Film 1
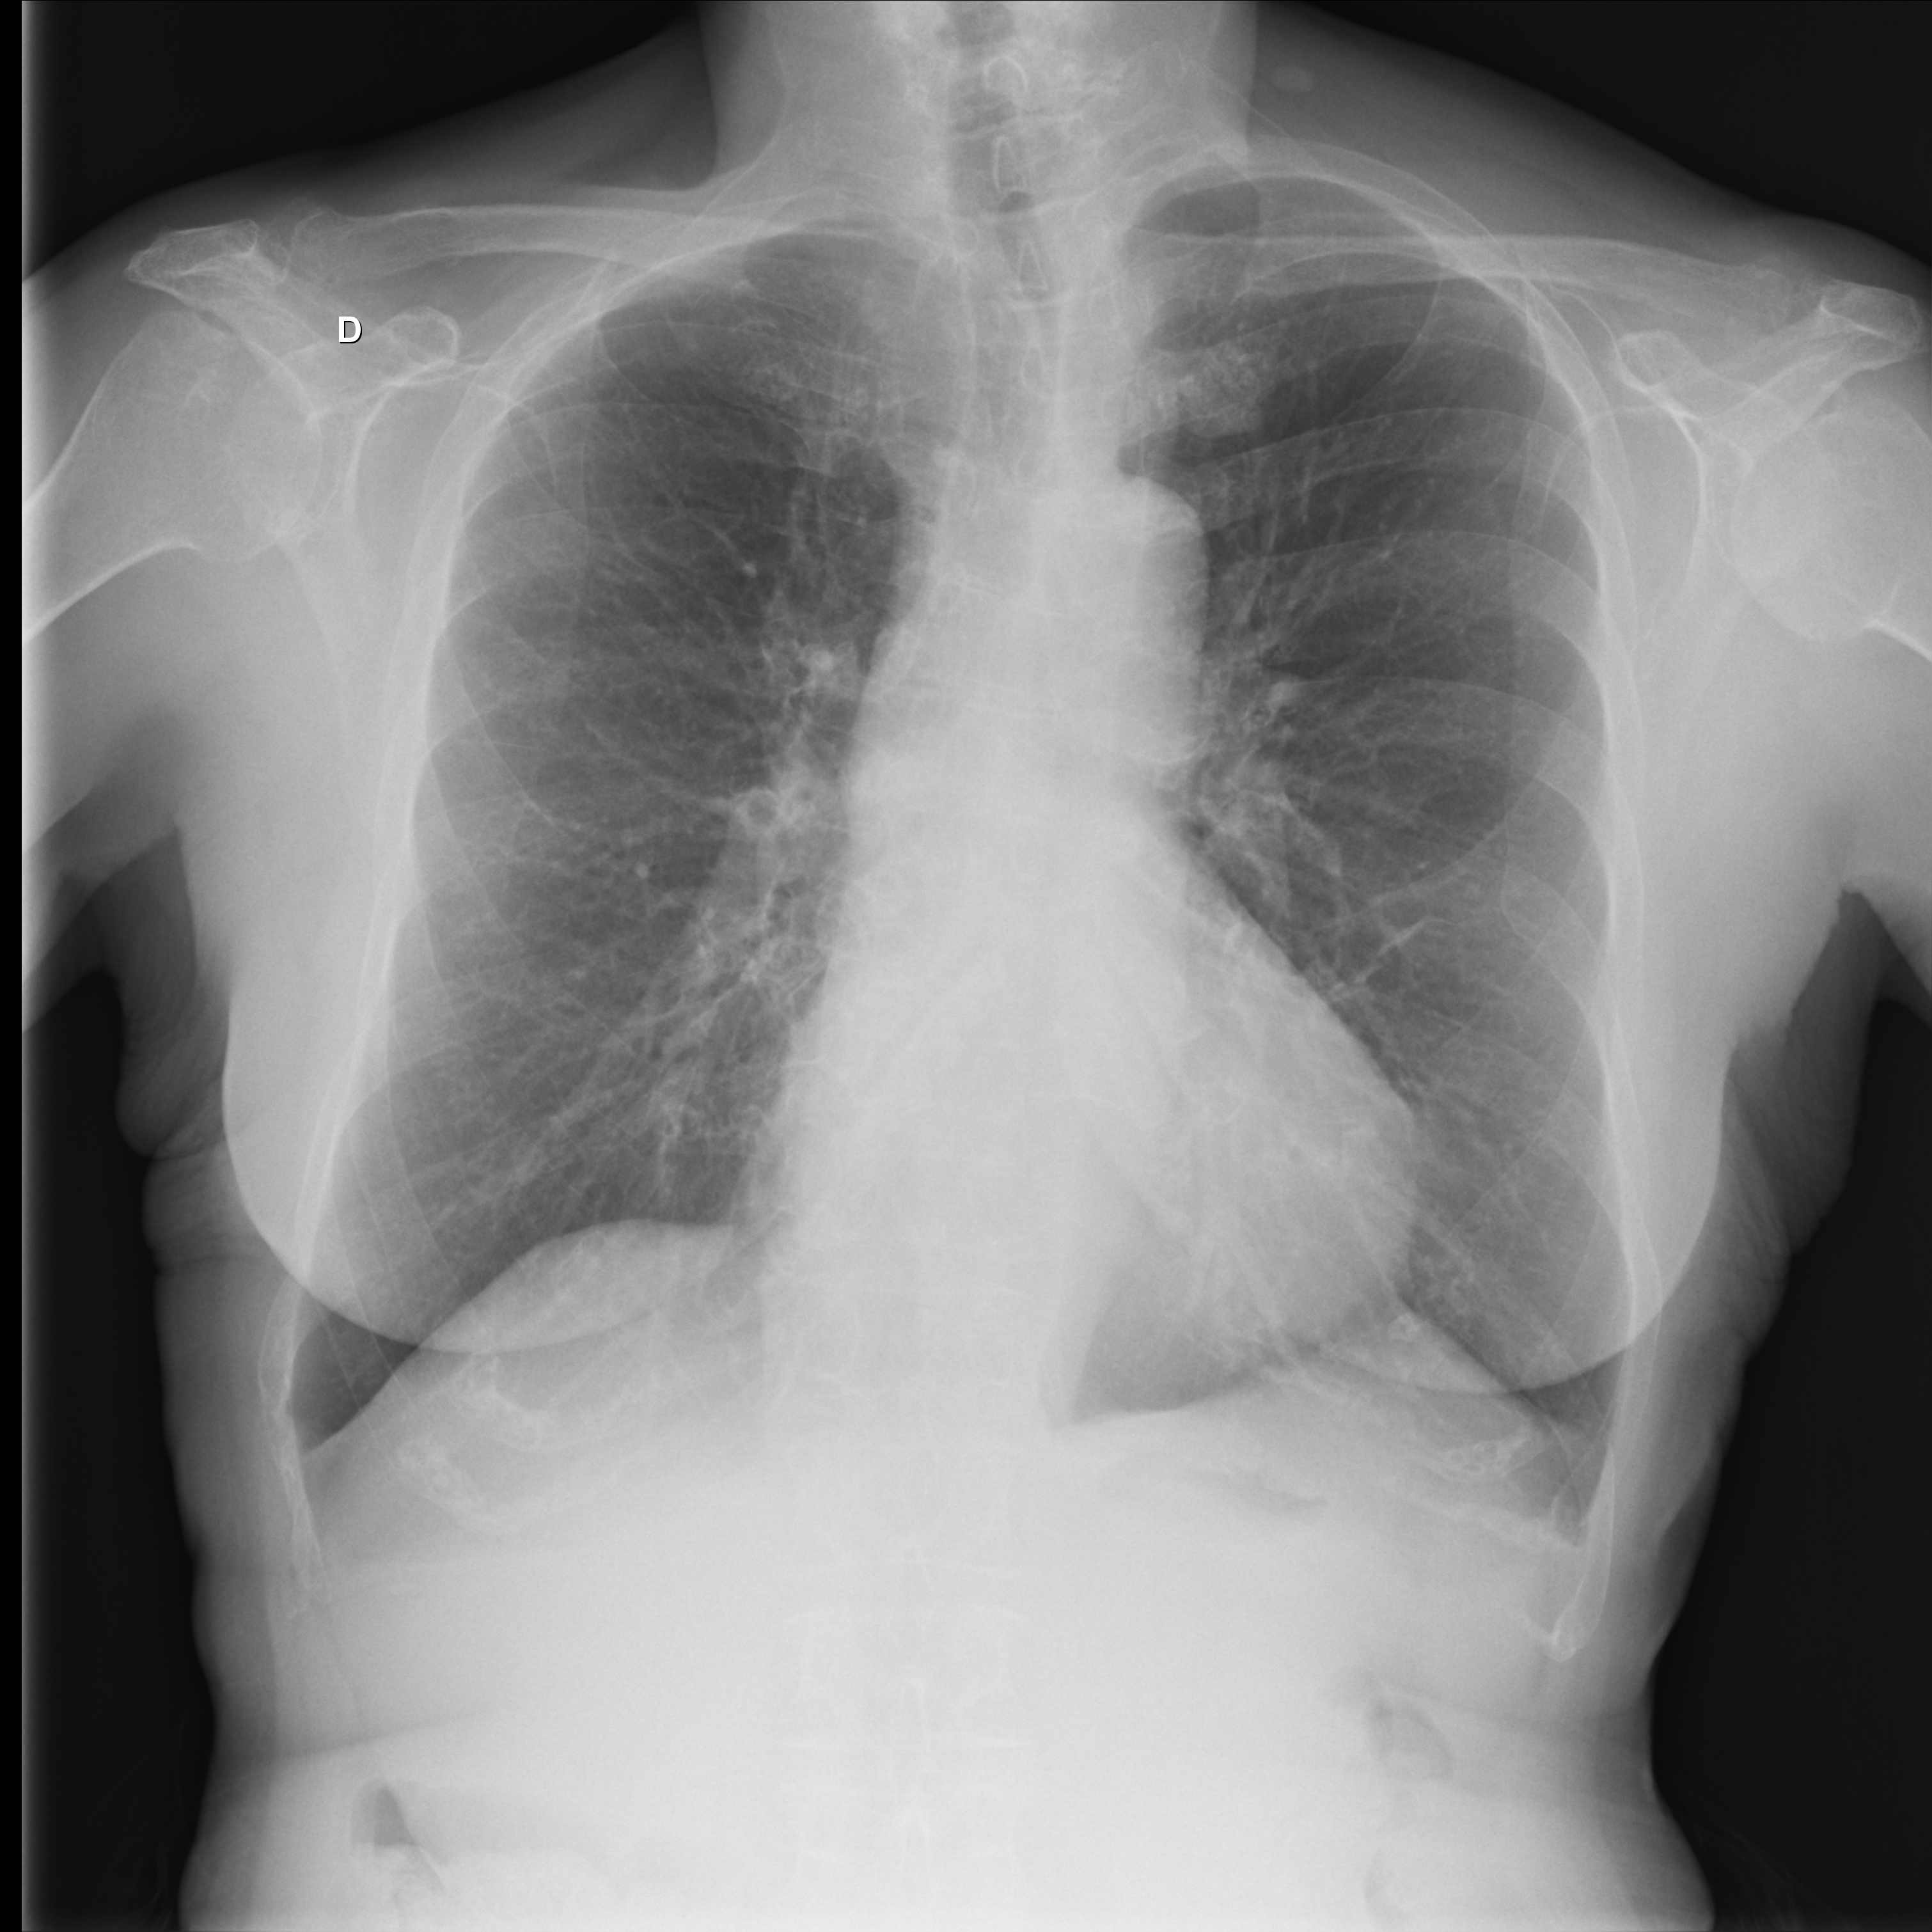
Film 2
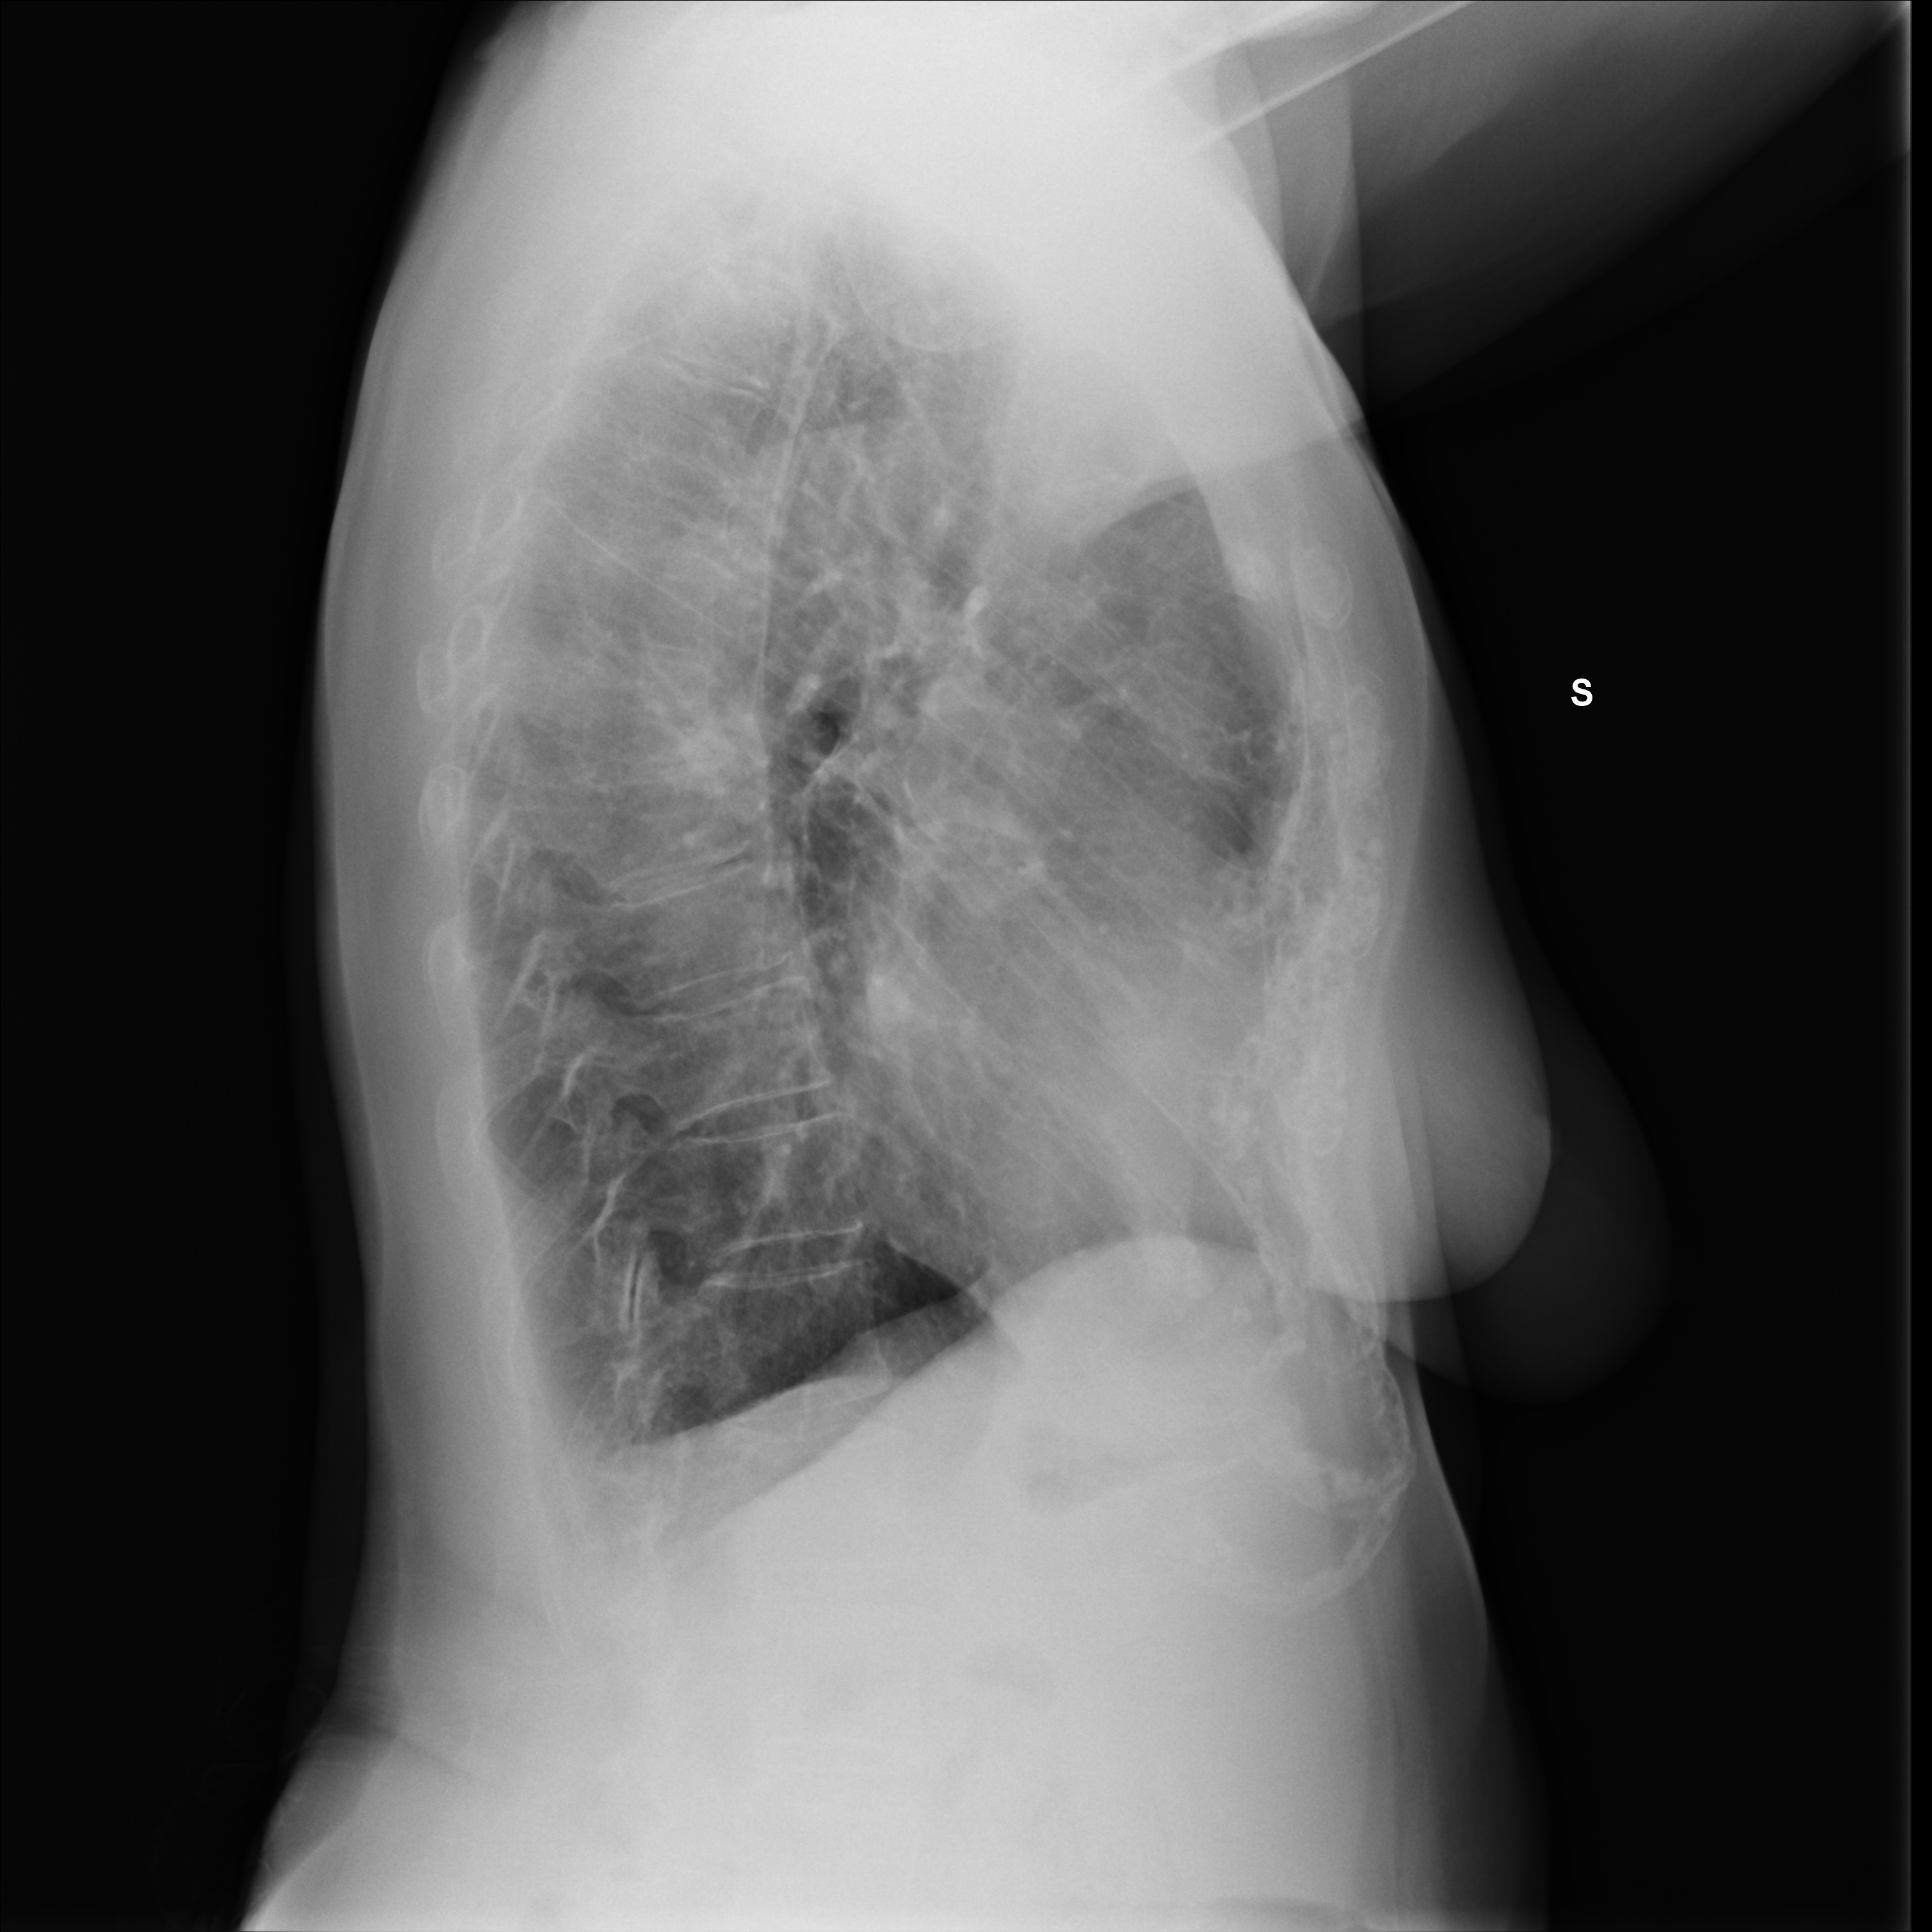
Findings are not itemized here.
Two chest films of the same patient: PA (Film 1), lateral (Film 2).
The nasopharyngeal swab was negative for SARS-CoV-2.
The examination was labelled as showing no apparent lung abnormality.